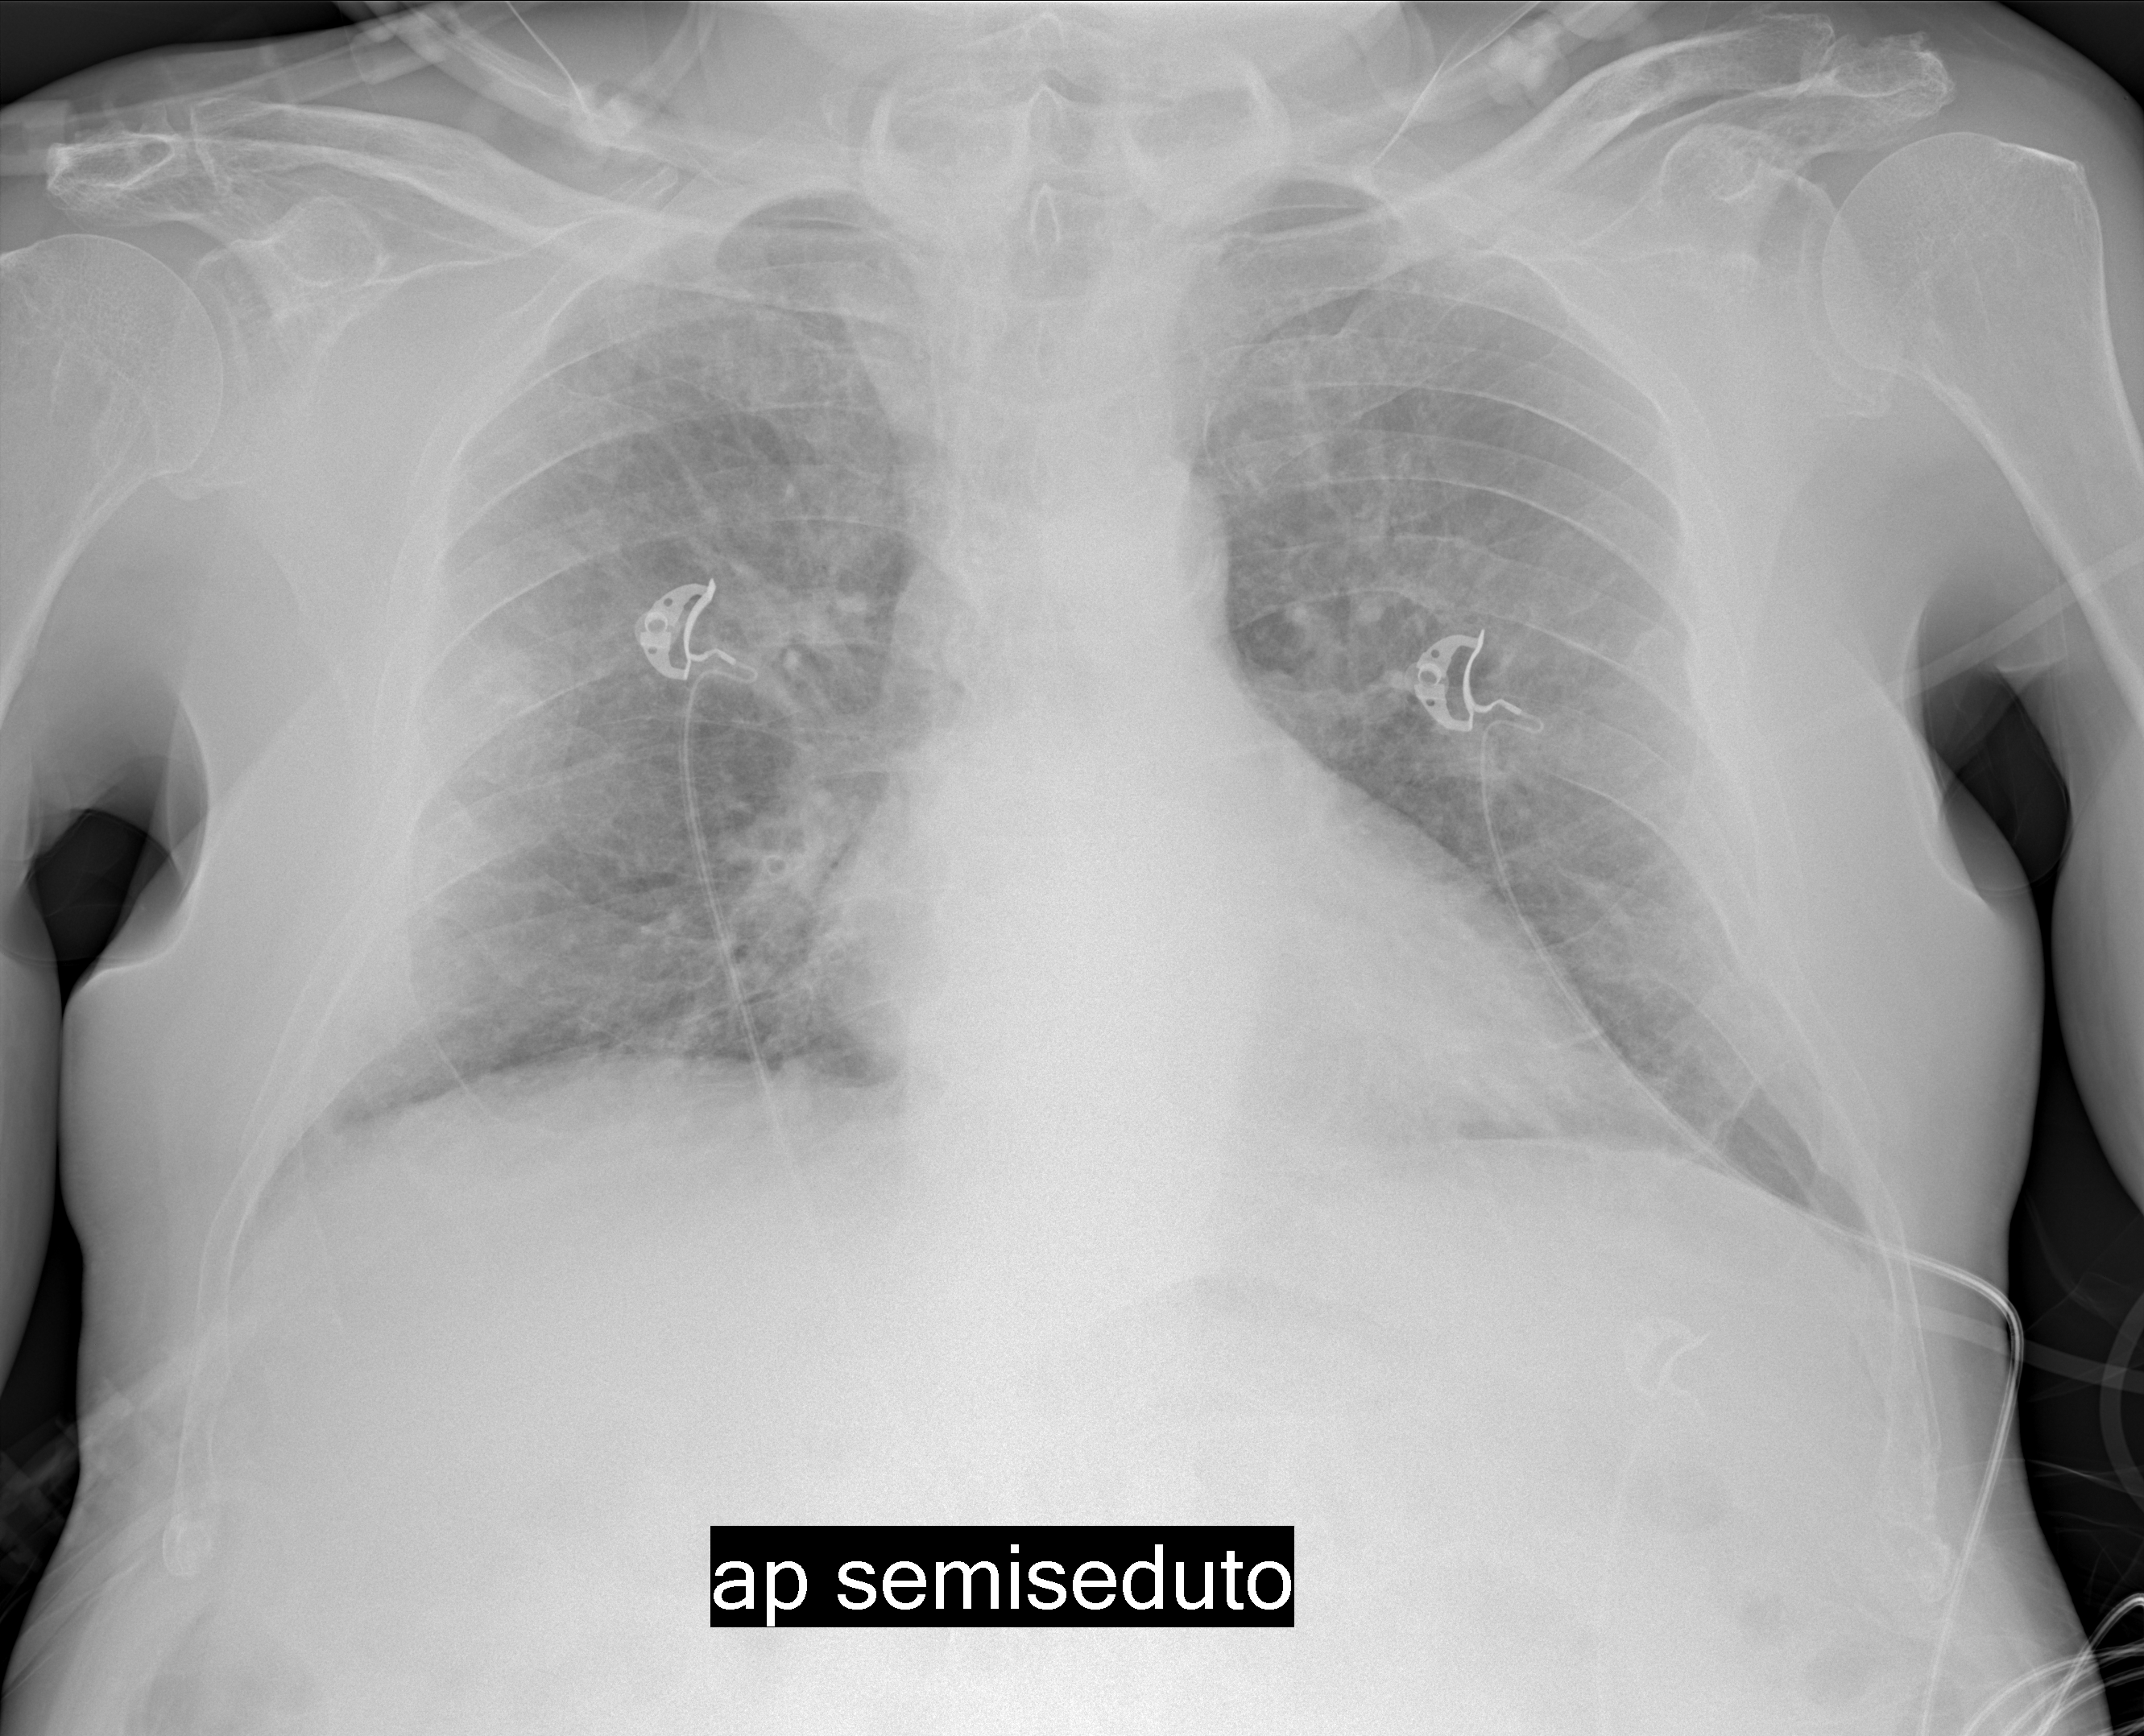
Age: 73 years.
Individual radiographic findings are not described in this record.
This is a radiograph of the chest.
A nasopharyngeal swab confirmed SARS-CoV-2 infection in this patient.
The examination was labelled abnormal by radiologists.